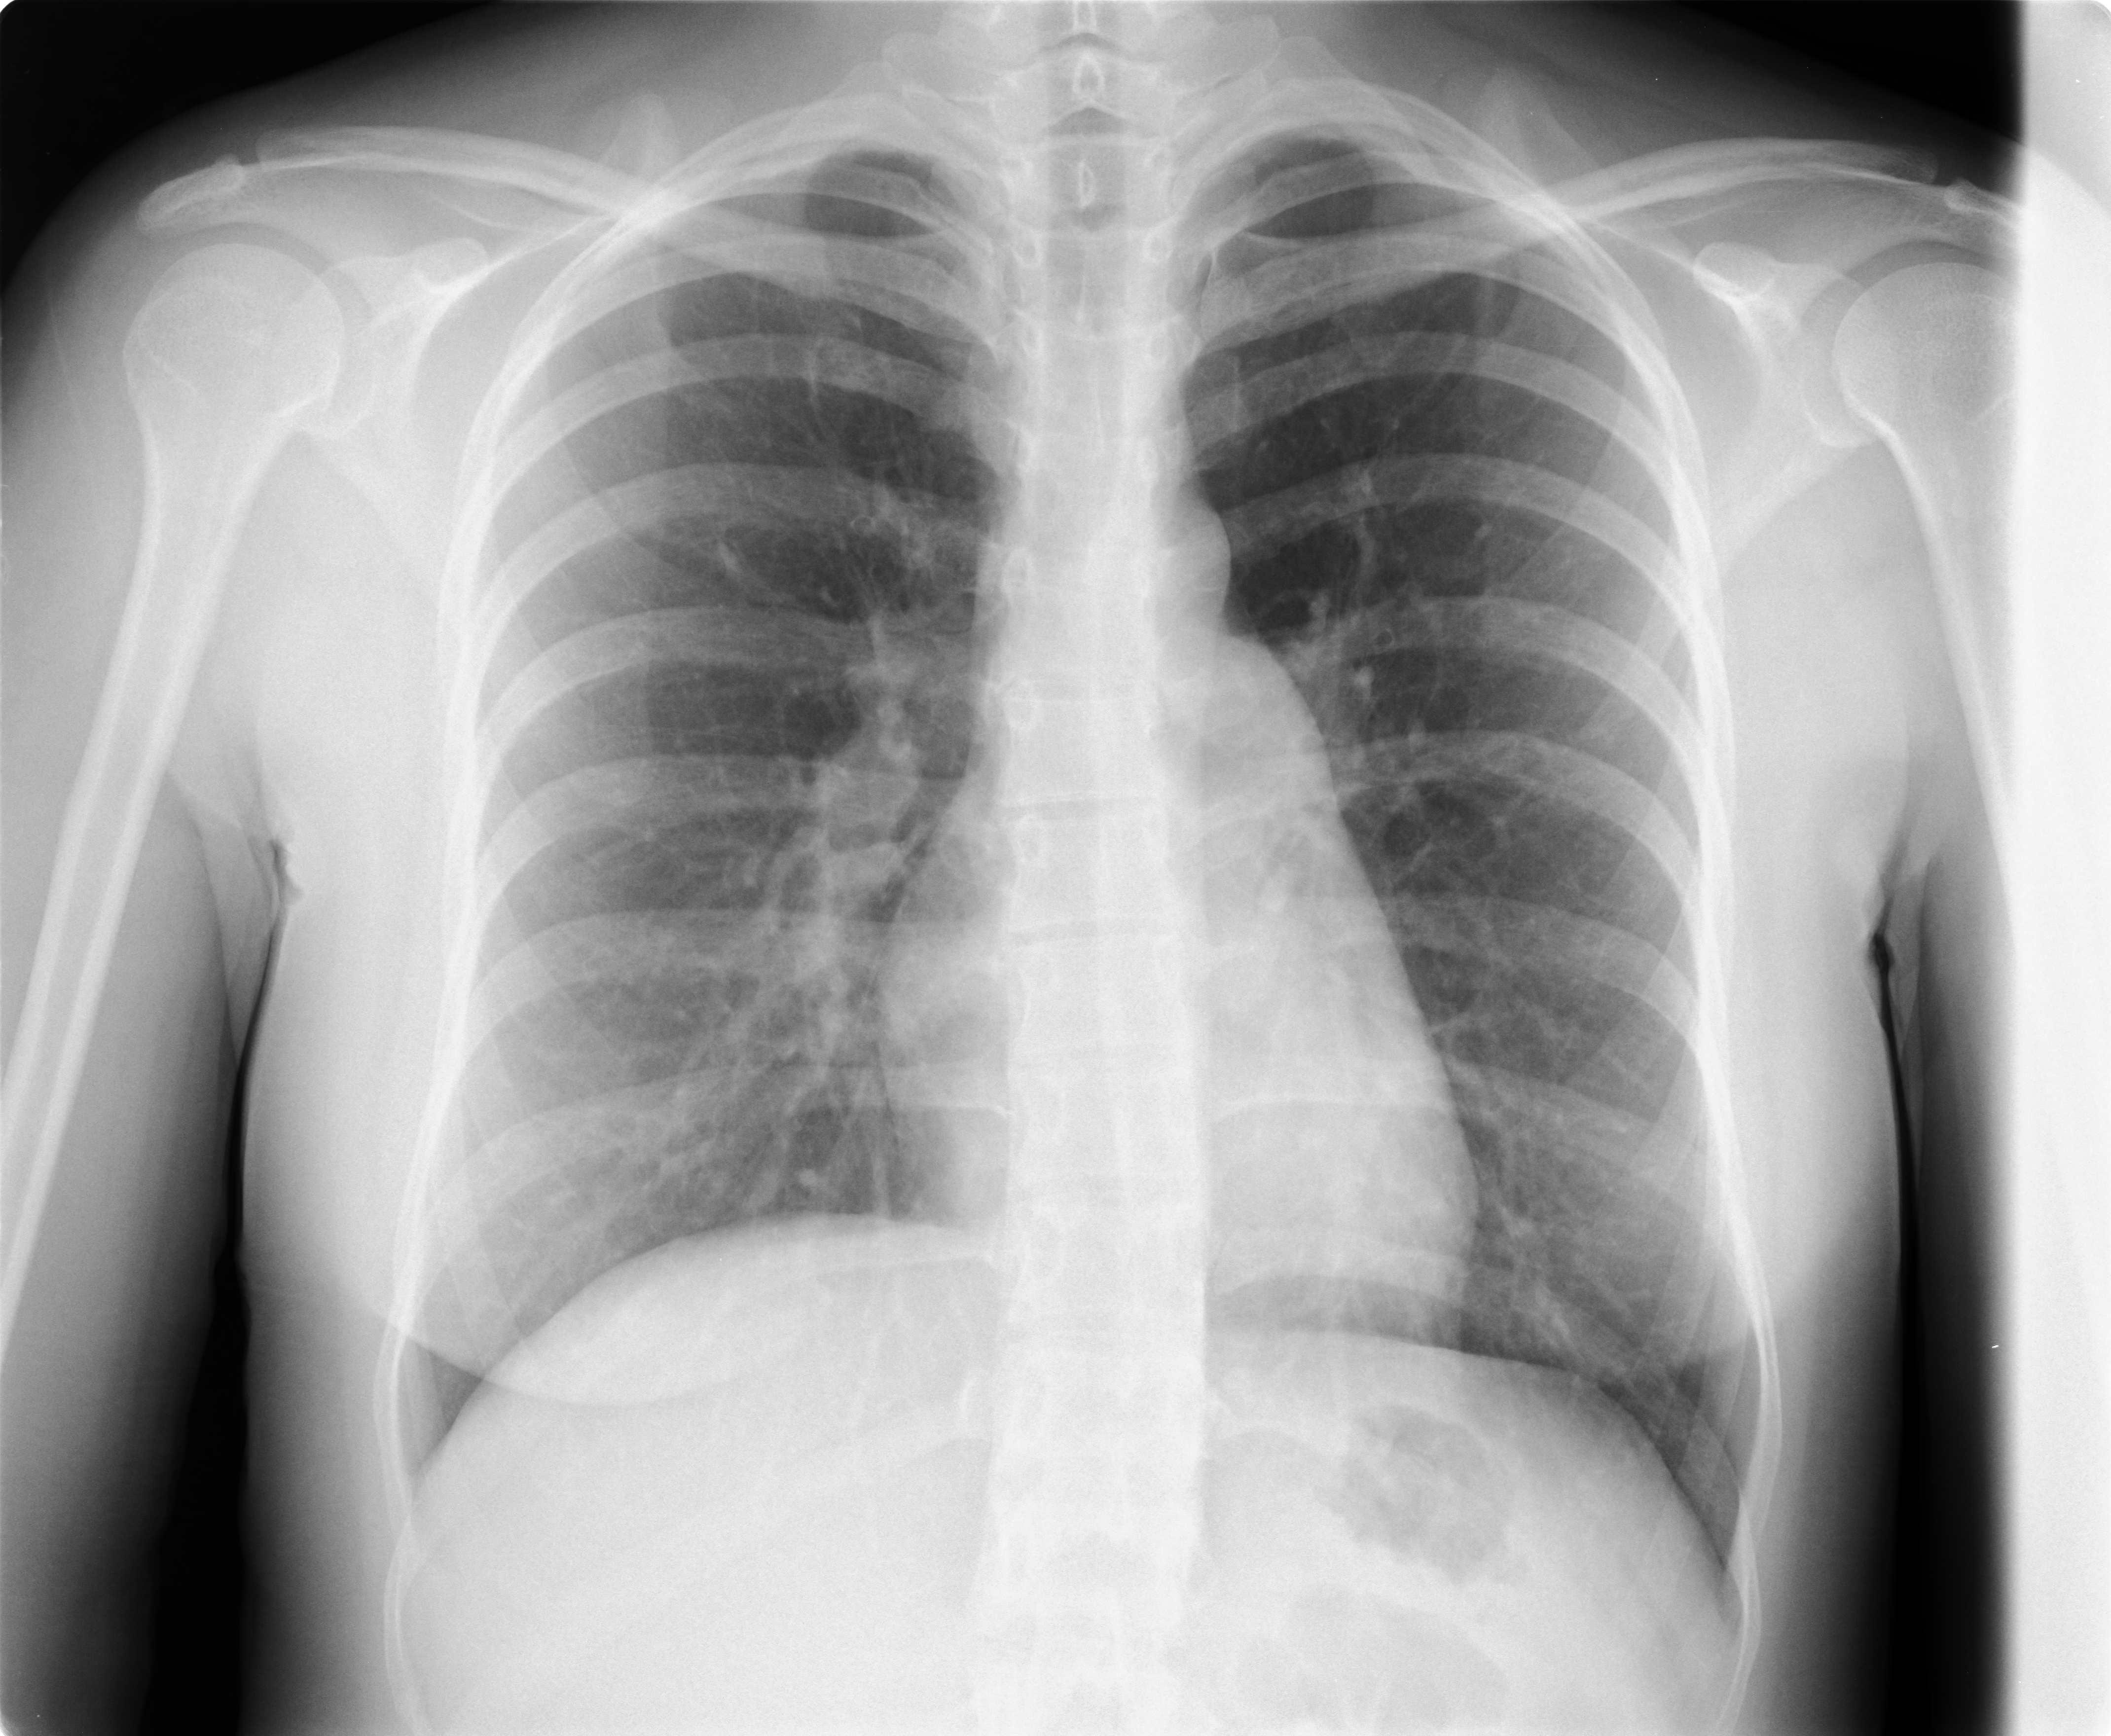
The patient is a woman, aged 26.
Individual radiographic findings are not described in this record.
This is a radiograph of the chest.
The nasopharyngeal swab was negative for SARS-CoV-2.
On radiologist review, no apparent lung pathology was seen.